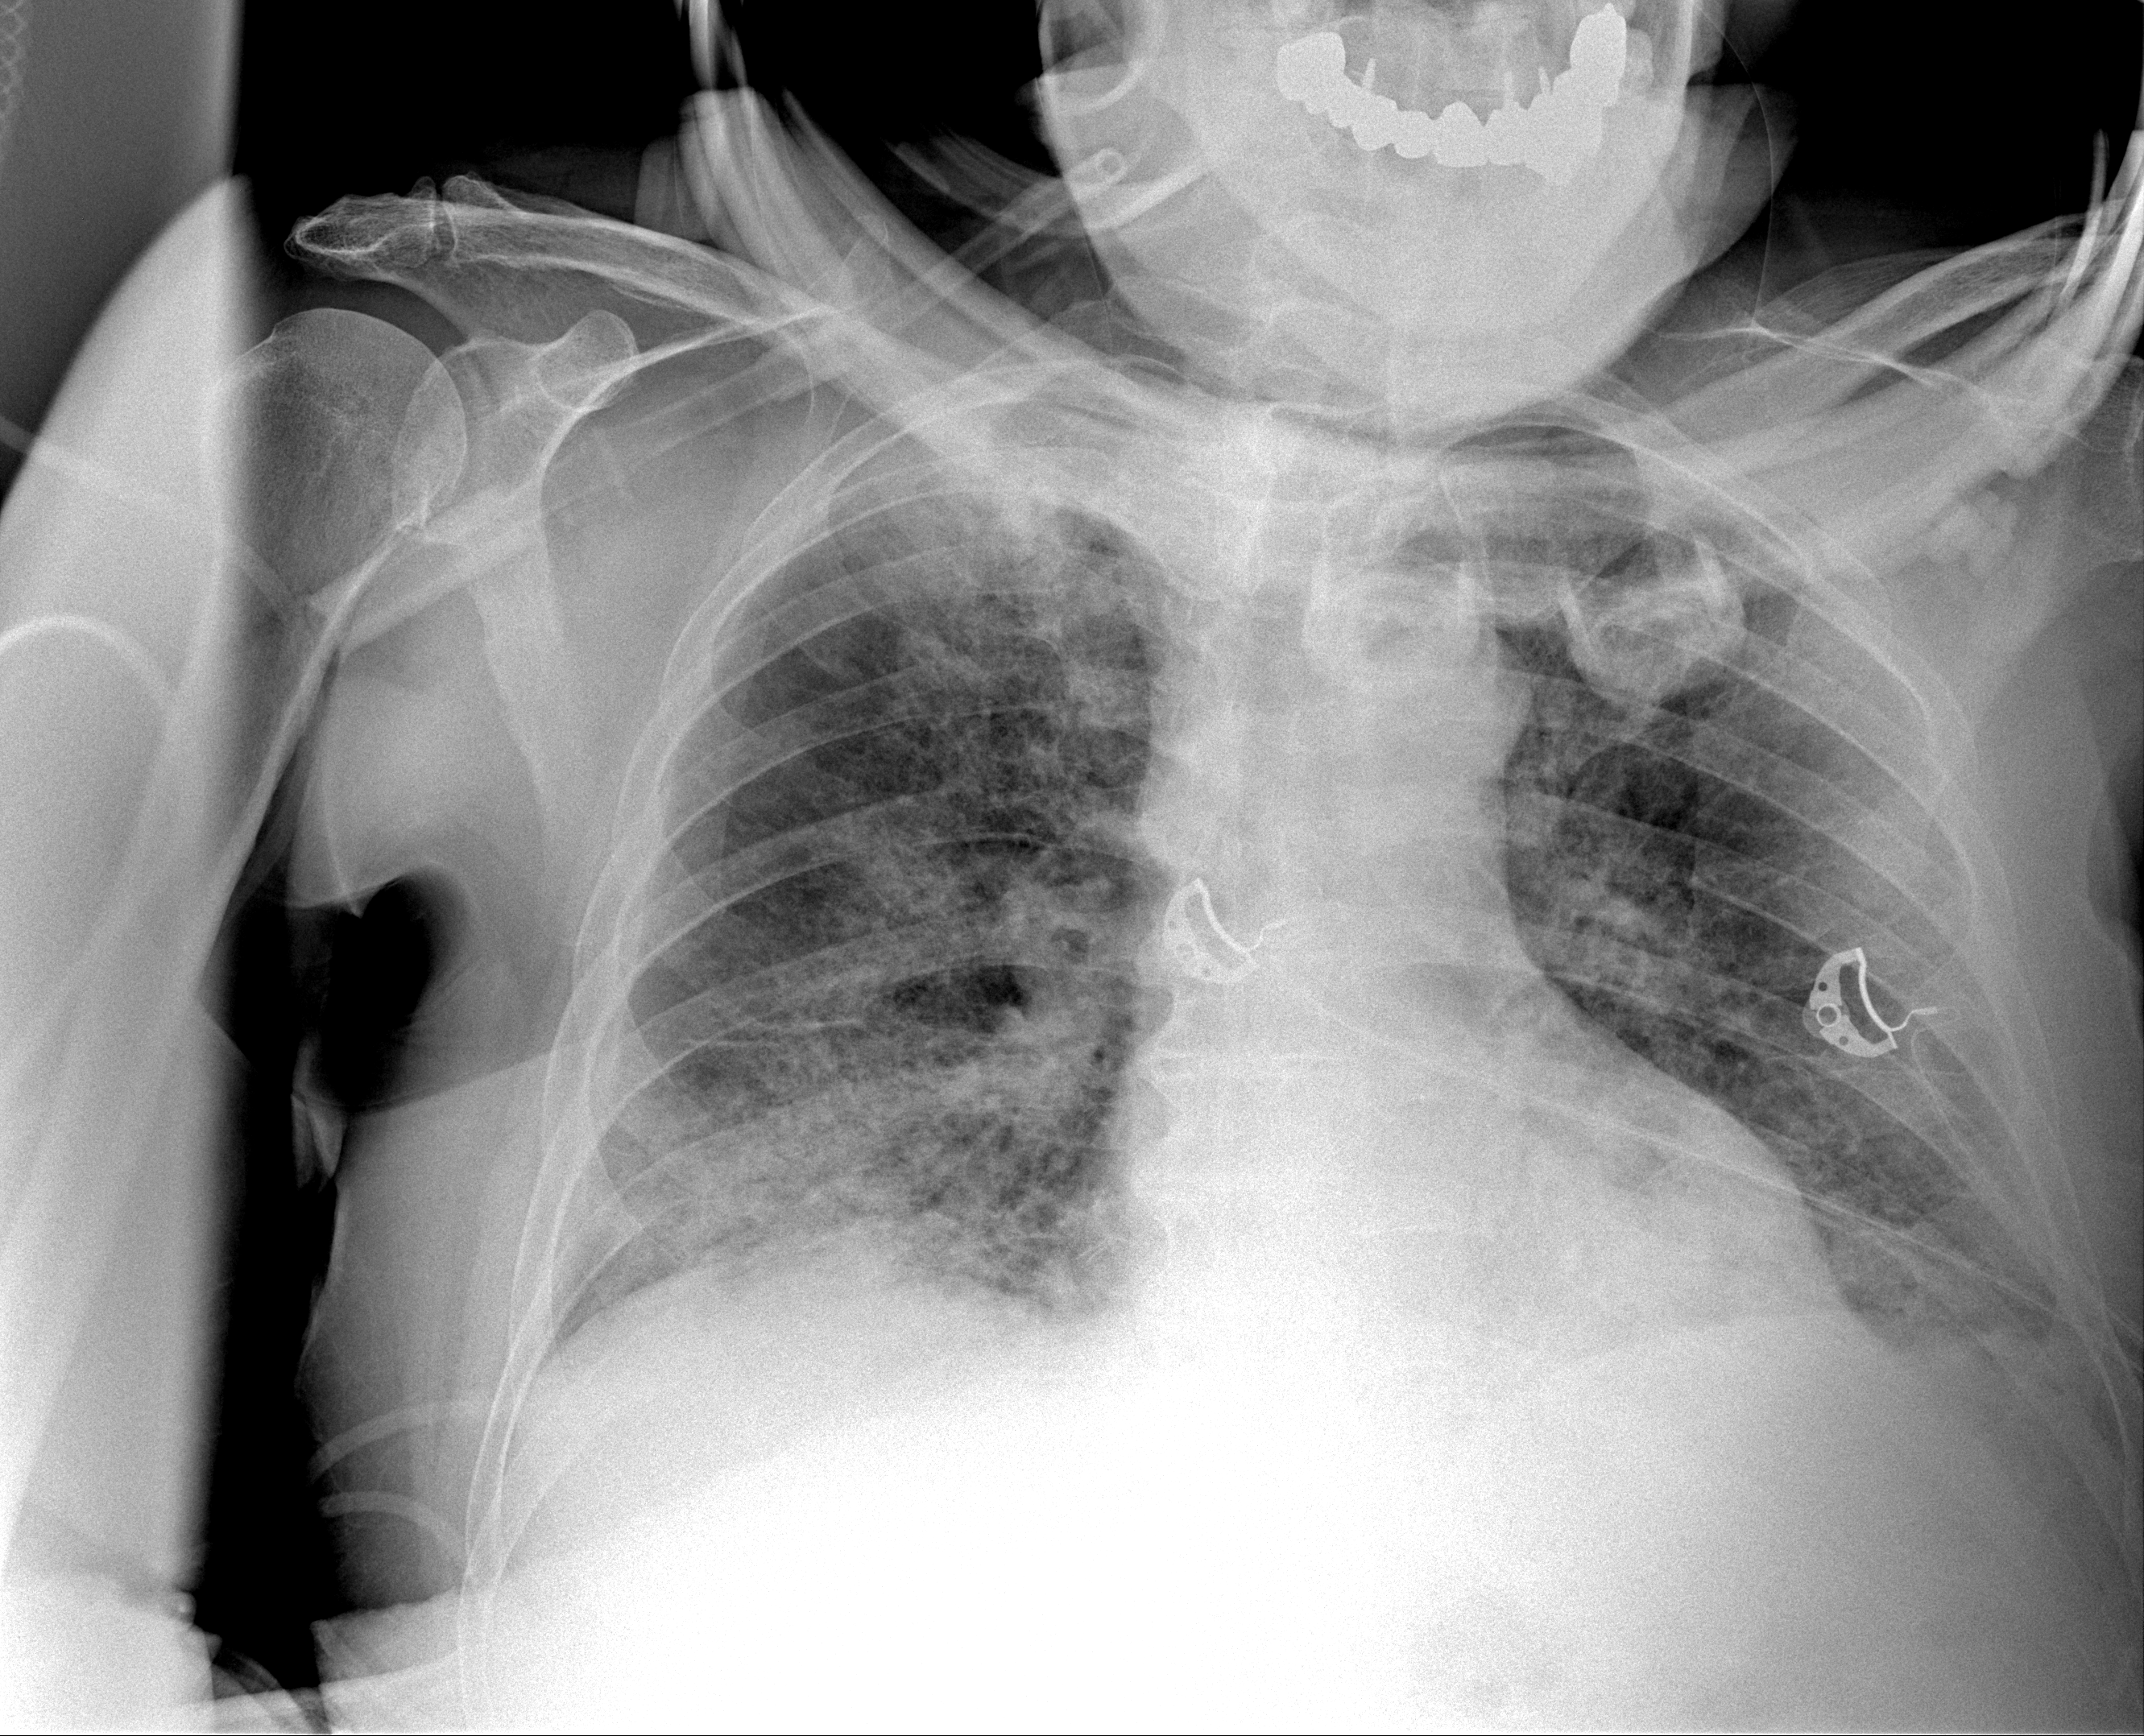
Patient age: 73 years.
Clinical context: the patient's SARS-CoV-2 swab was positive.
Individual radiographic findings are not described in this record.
Examination: CXR
Projection: AP (anteroposterior)
Sex: male
Radiologist review: abnormal finding present